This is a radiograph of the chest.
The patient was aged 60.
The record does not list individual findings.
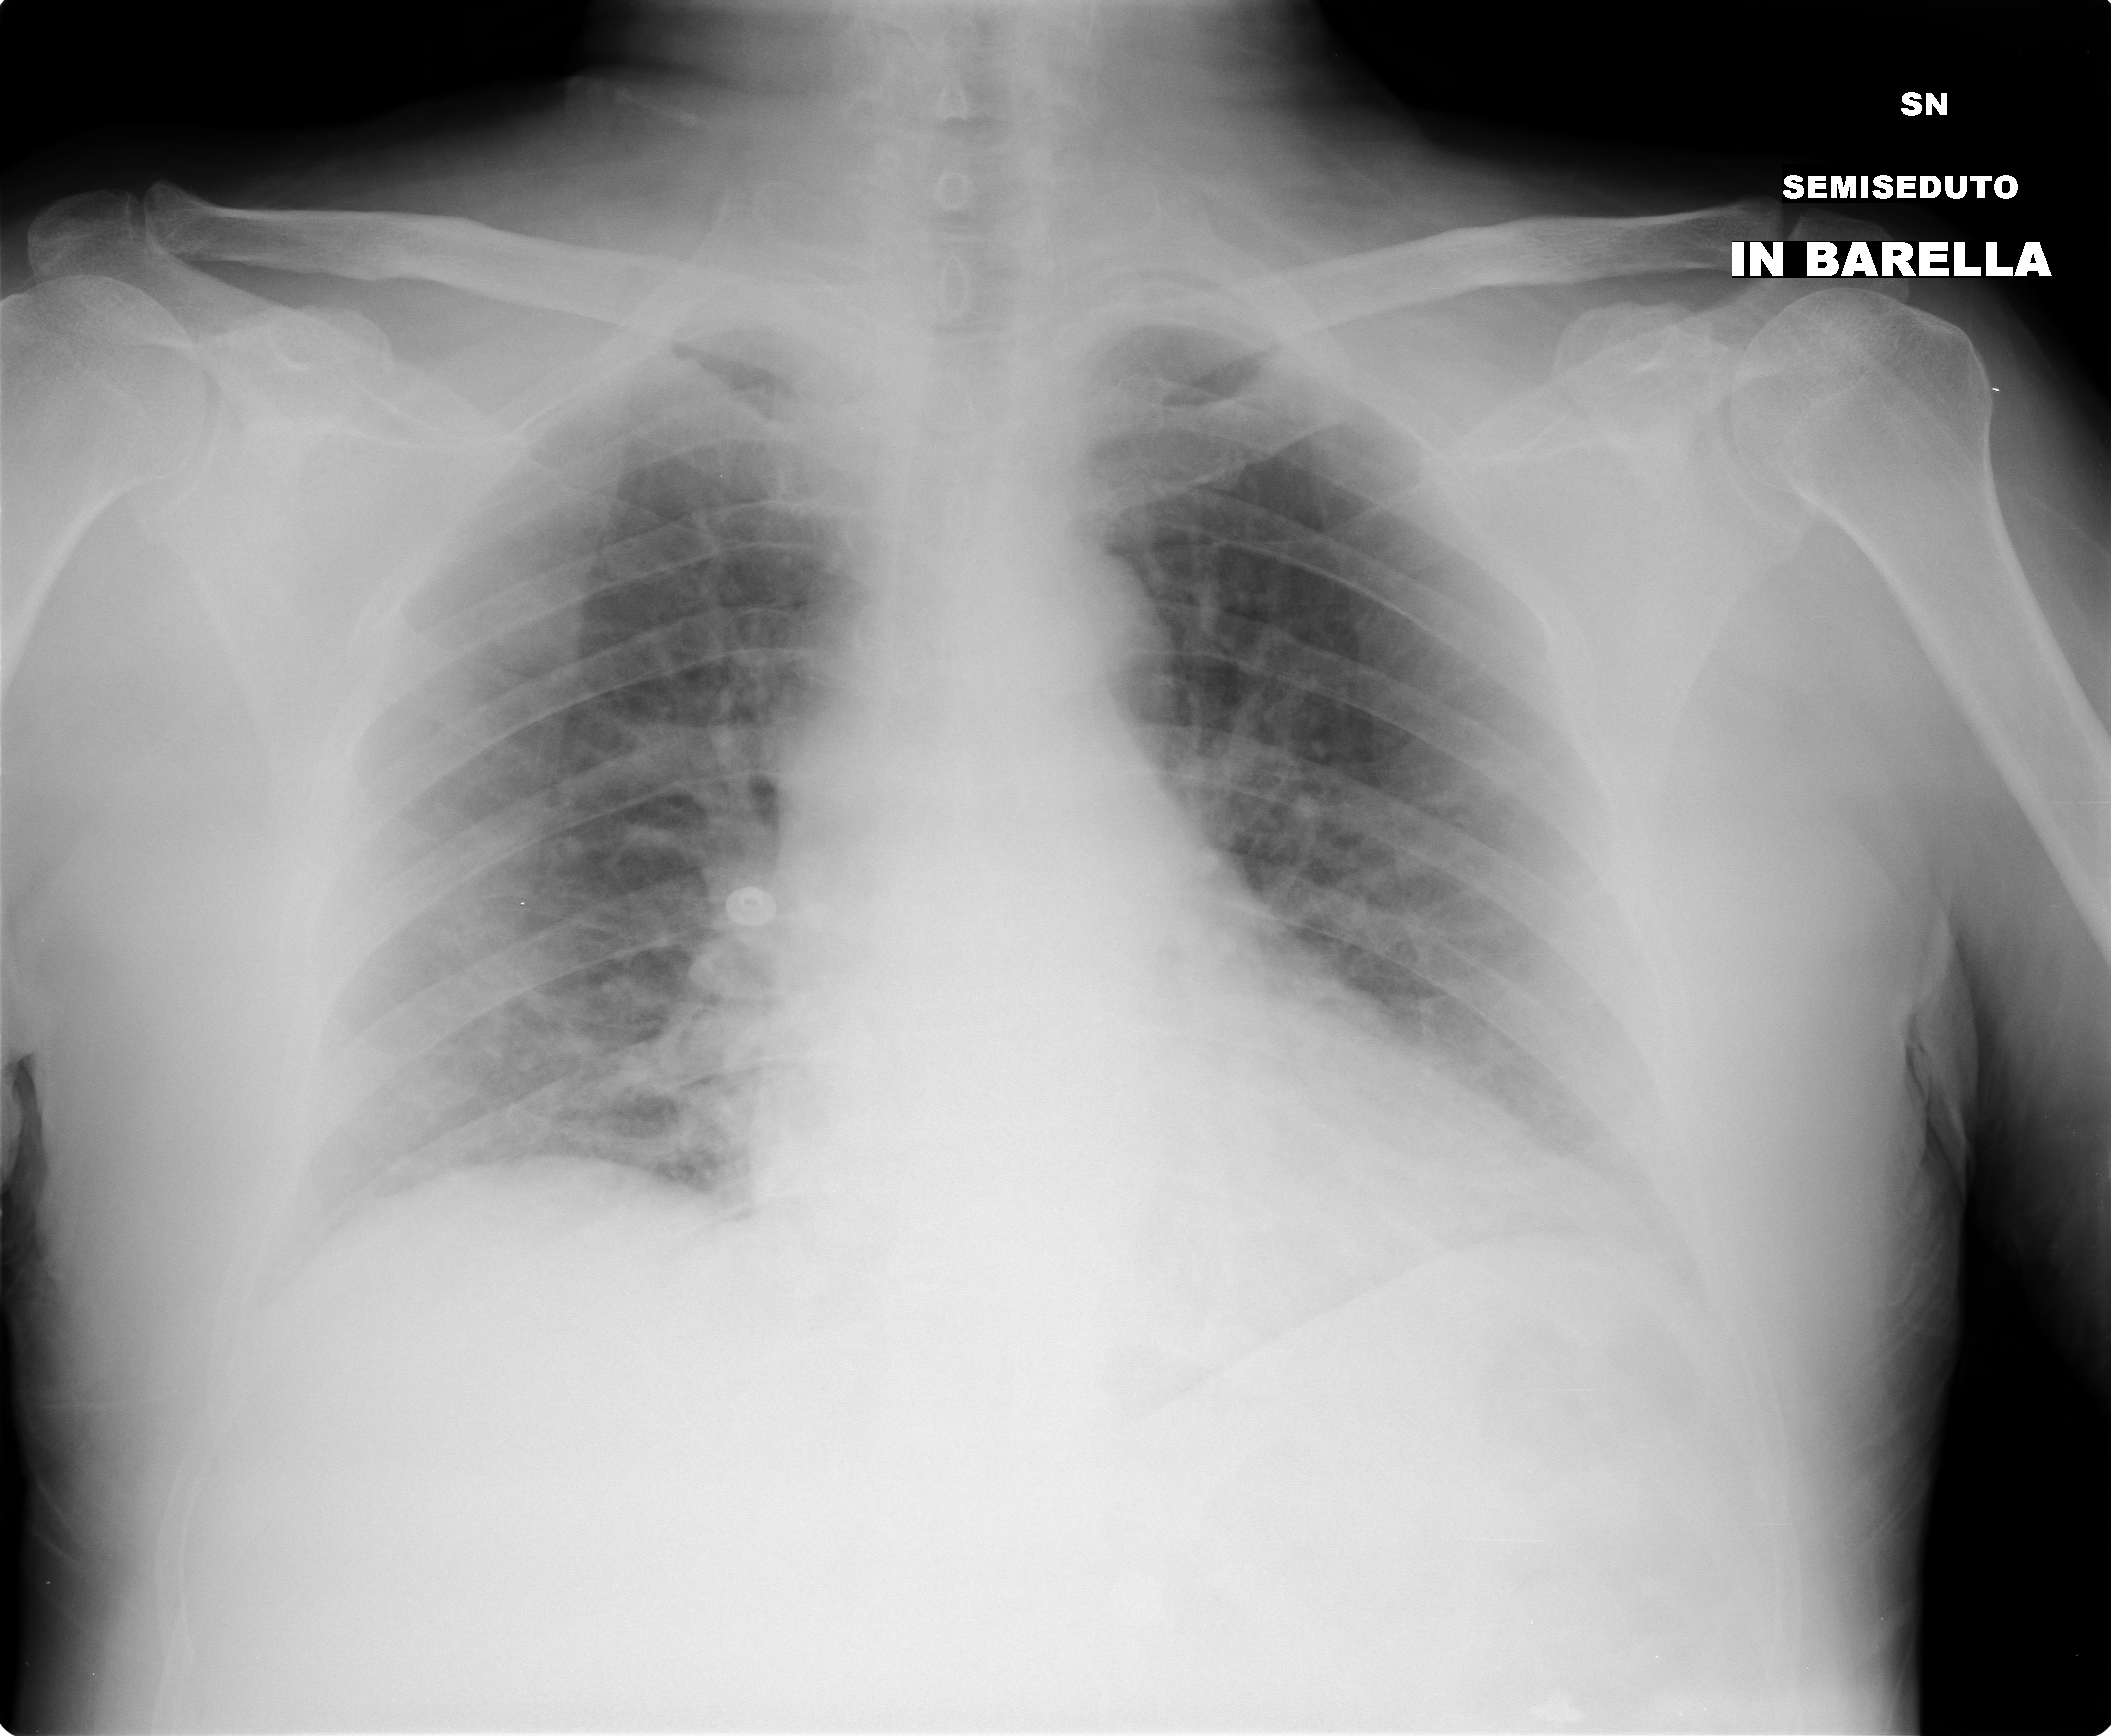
{
  "sex": "male",
  "radiologist_review": "no apparent lung finding recorded",
  "covid19_swab": "positive"
}